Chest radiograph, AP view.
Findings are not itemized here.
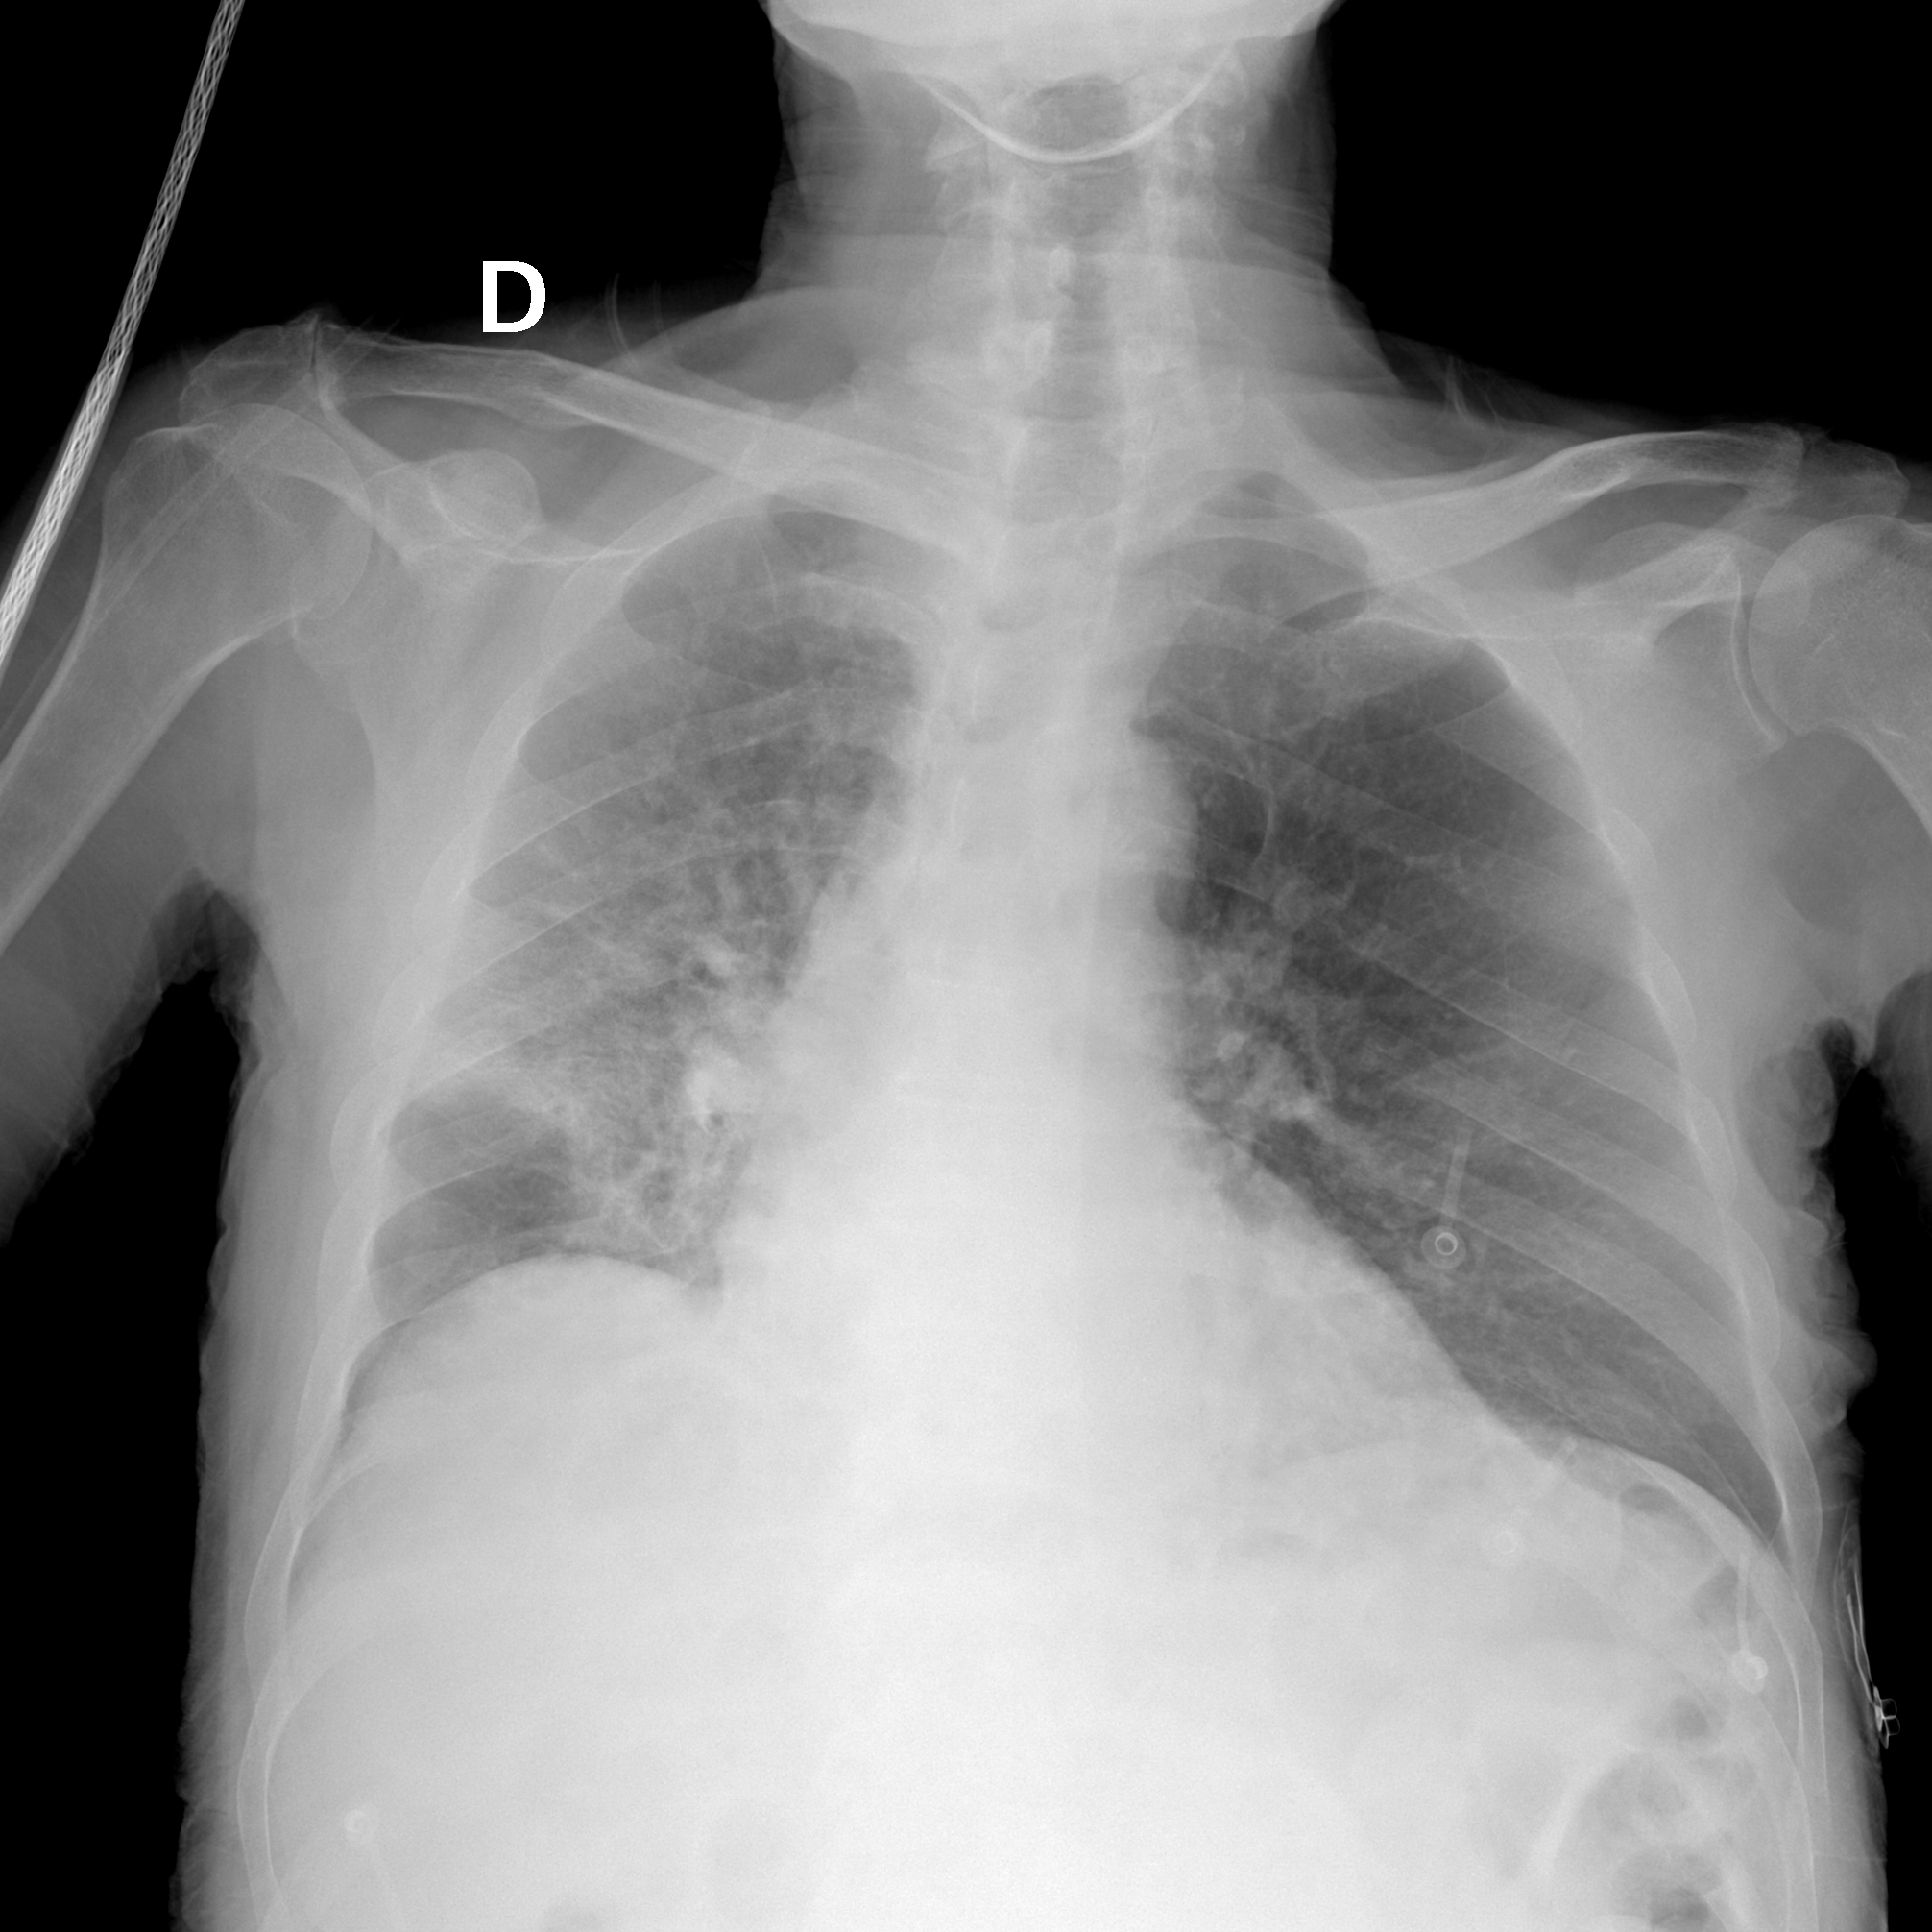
COVID-19 swab result:
Positive.